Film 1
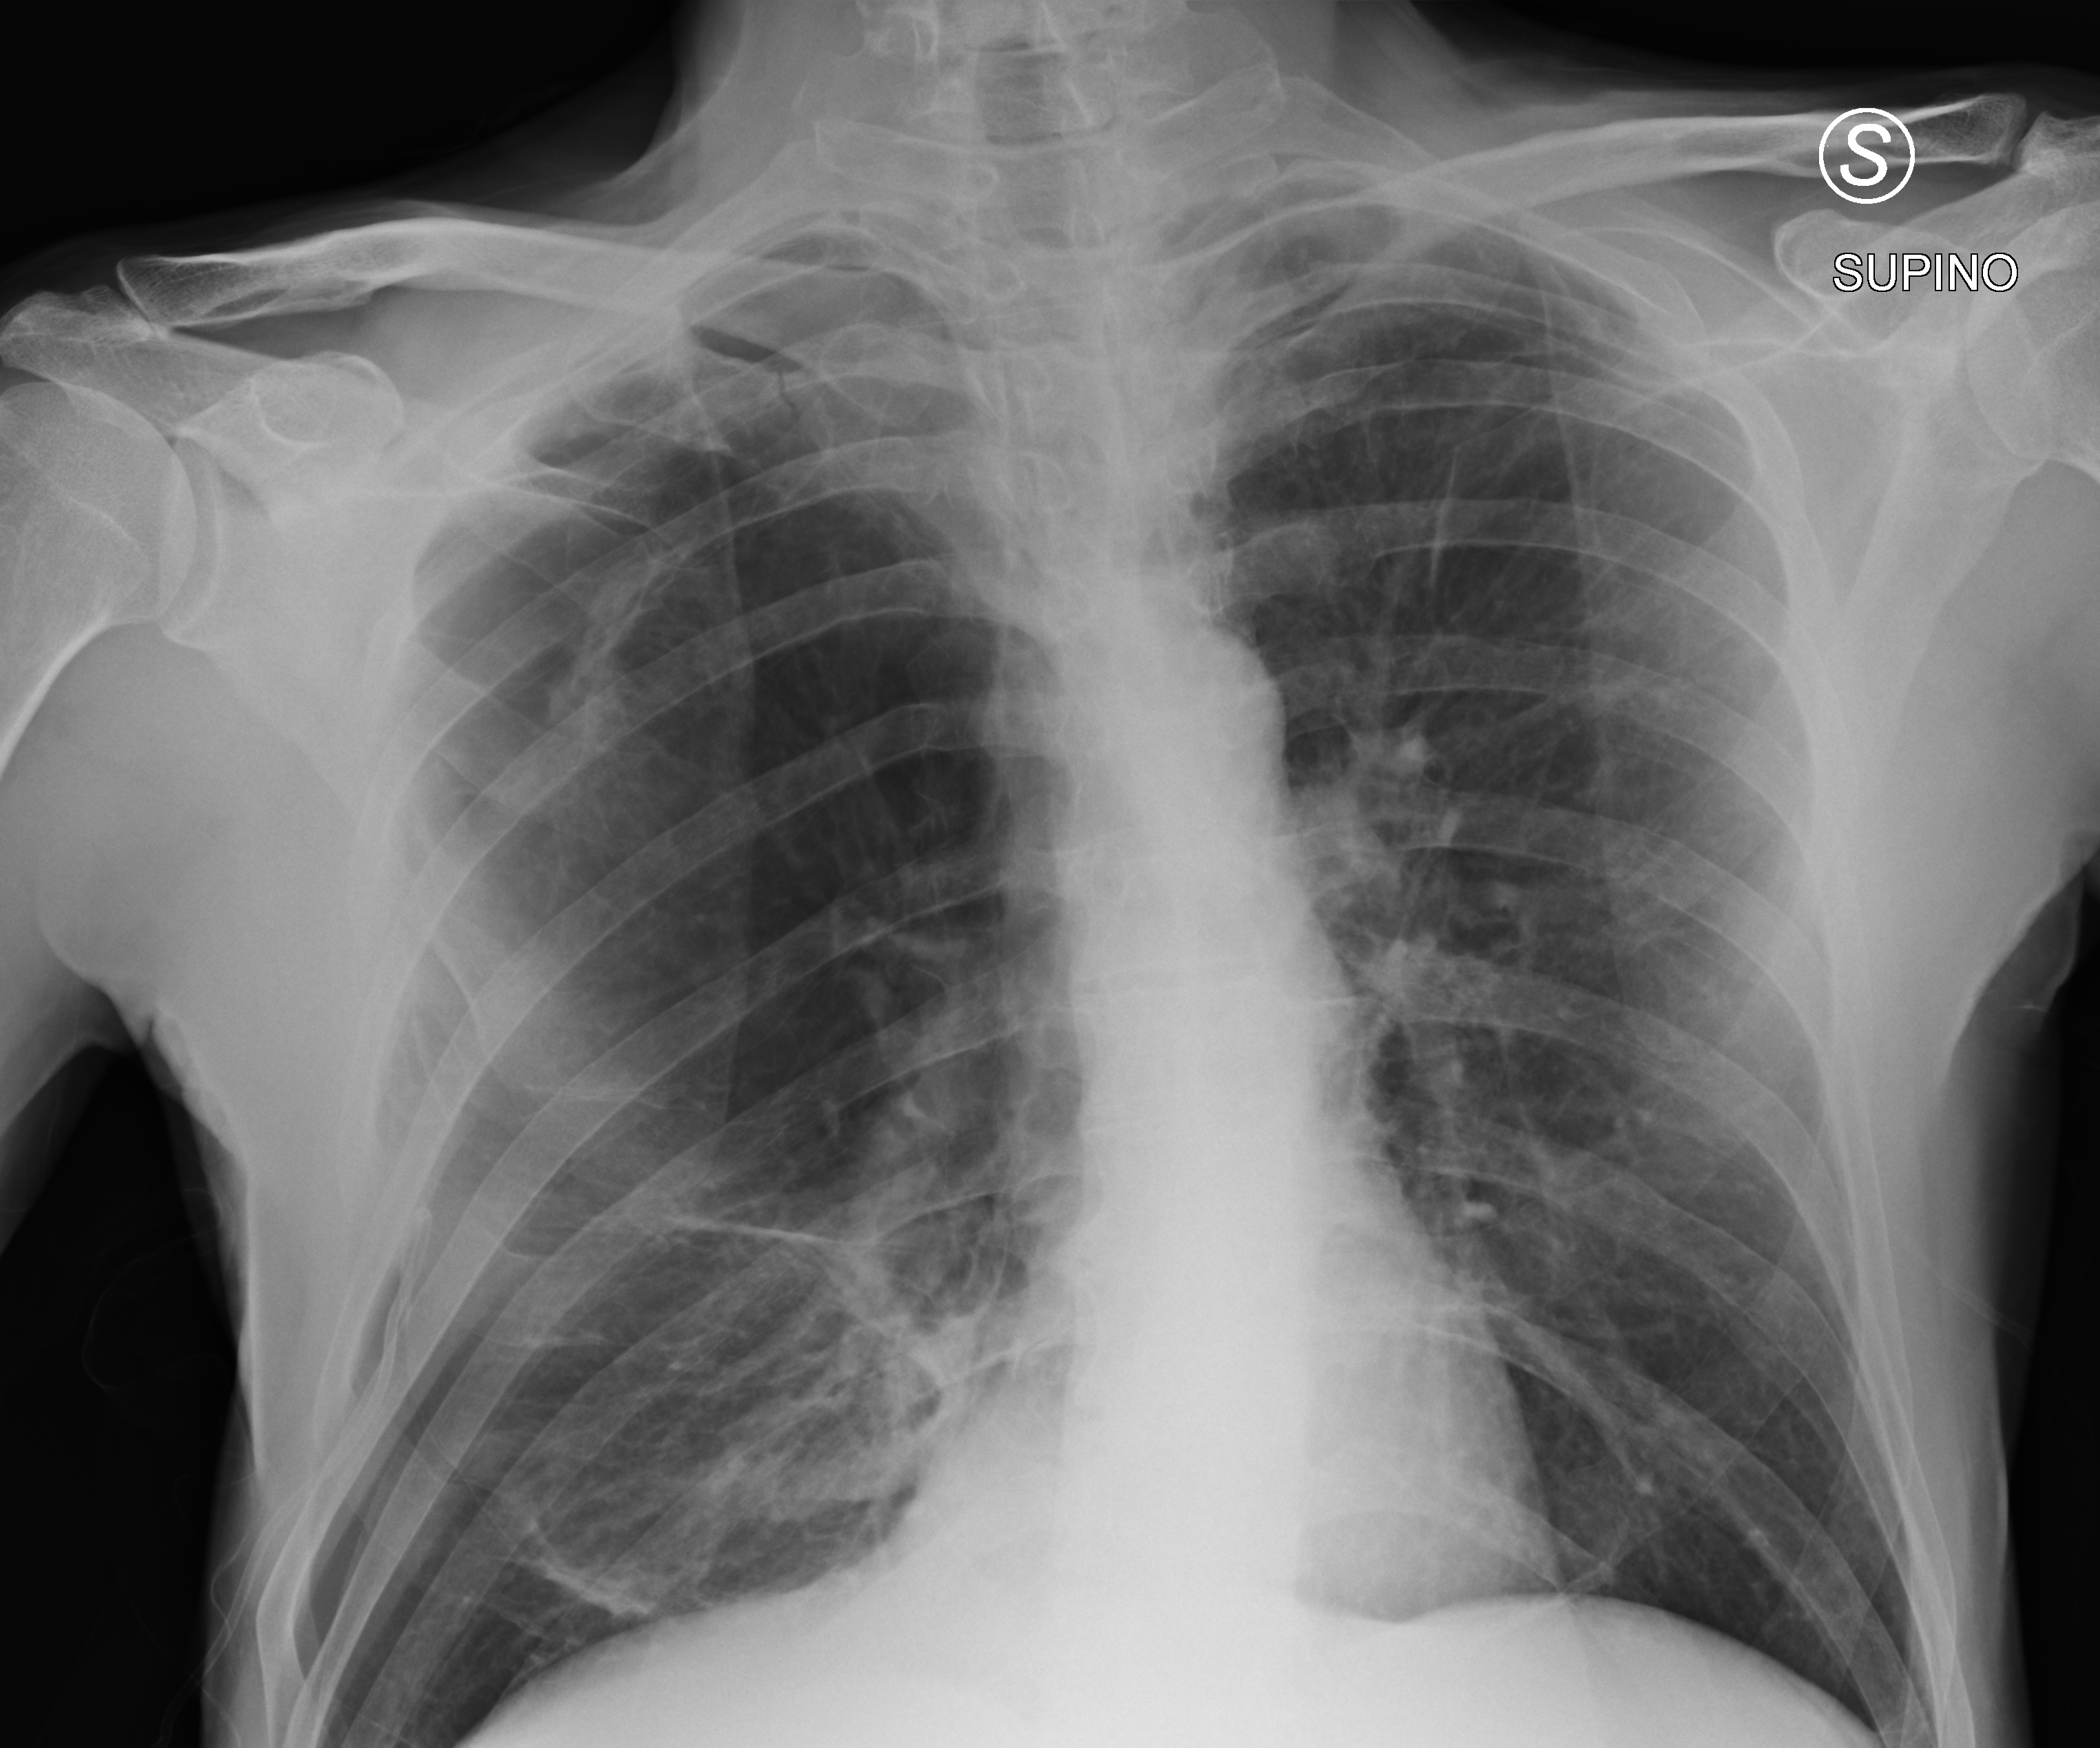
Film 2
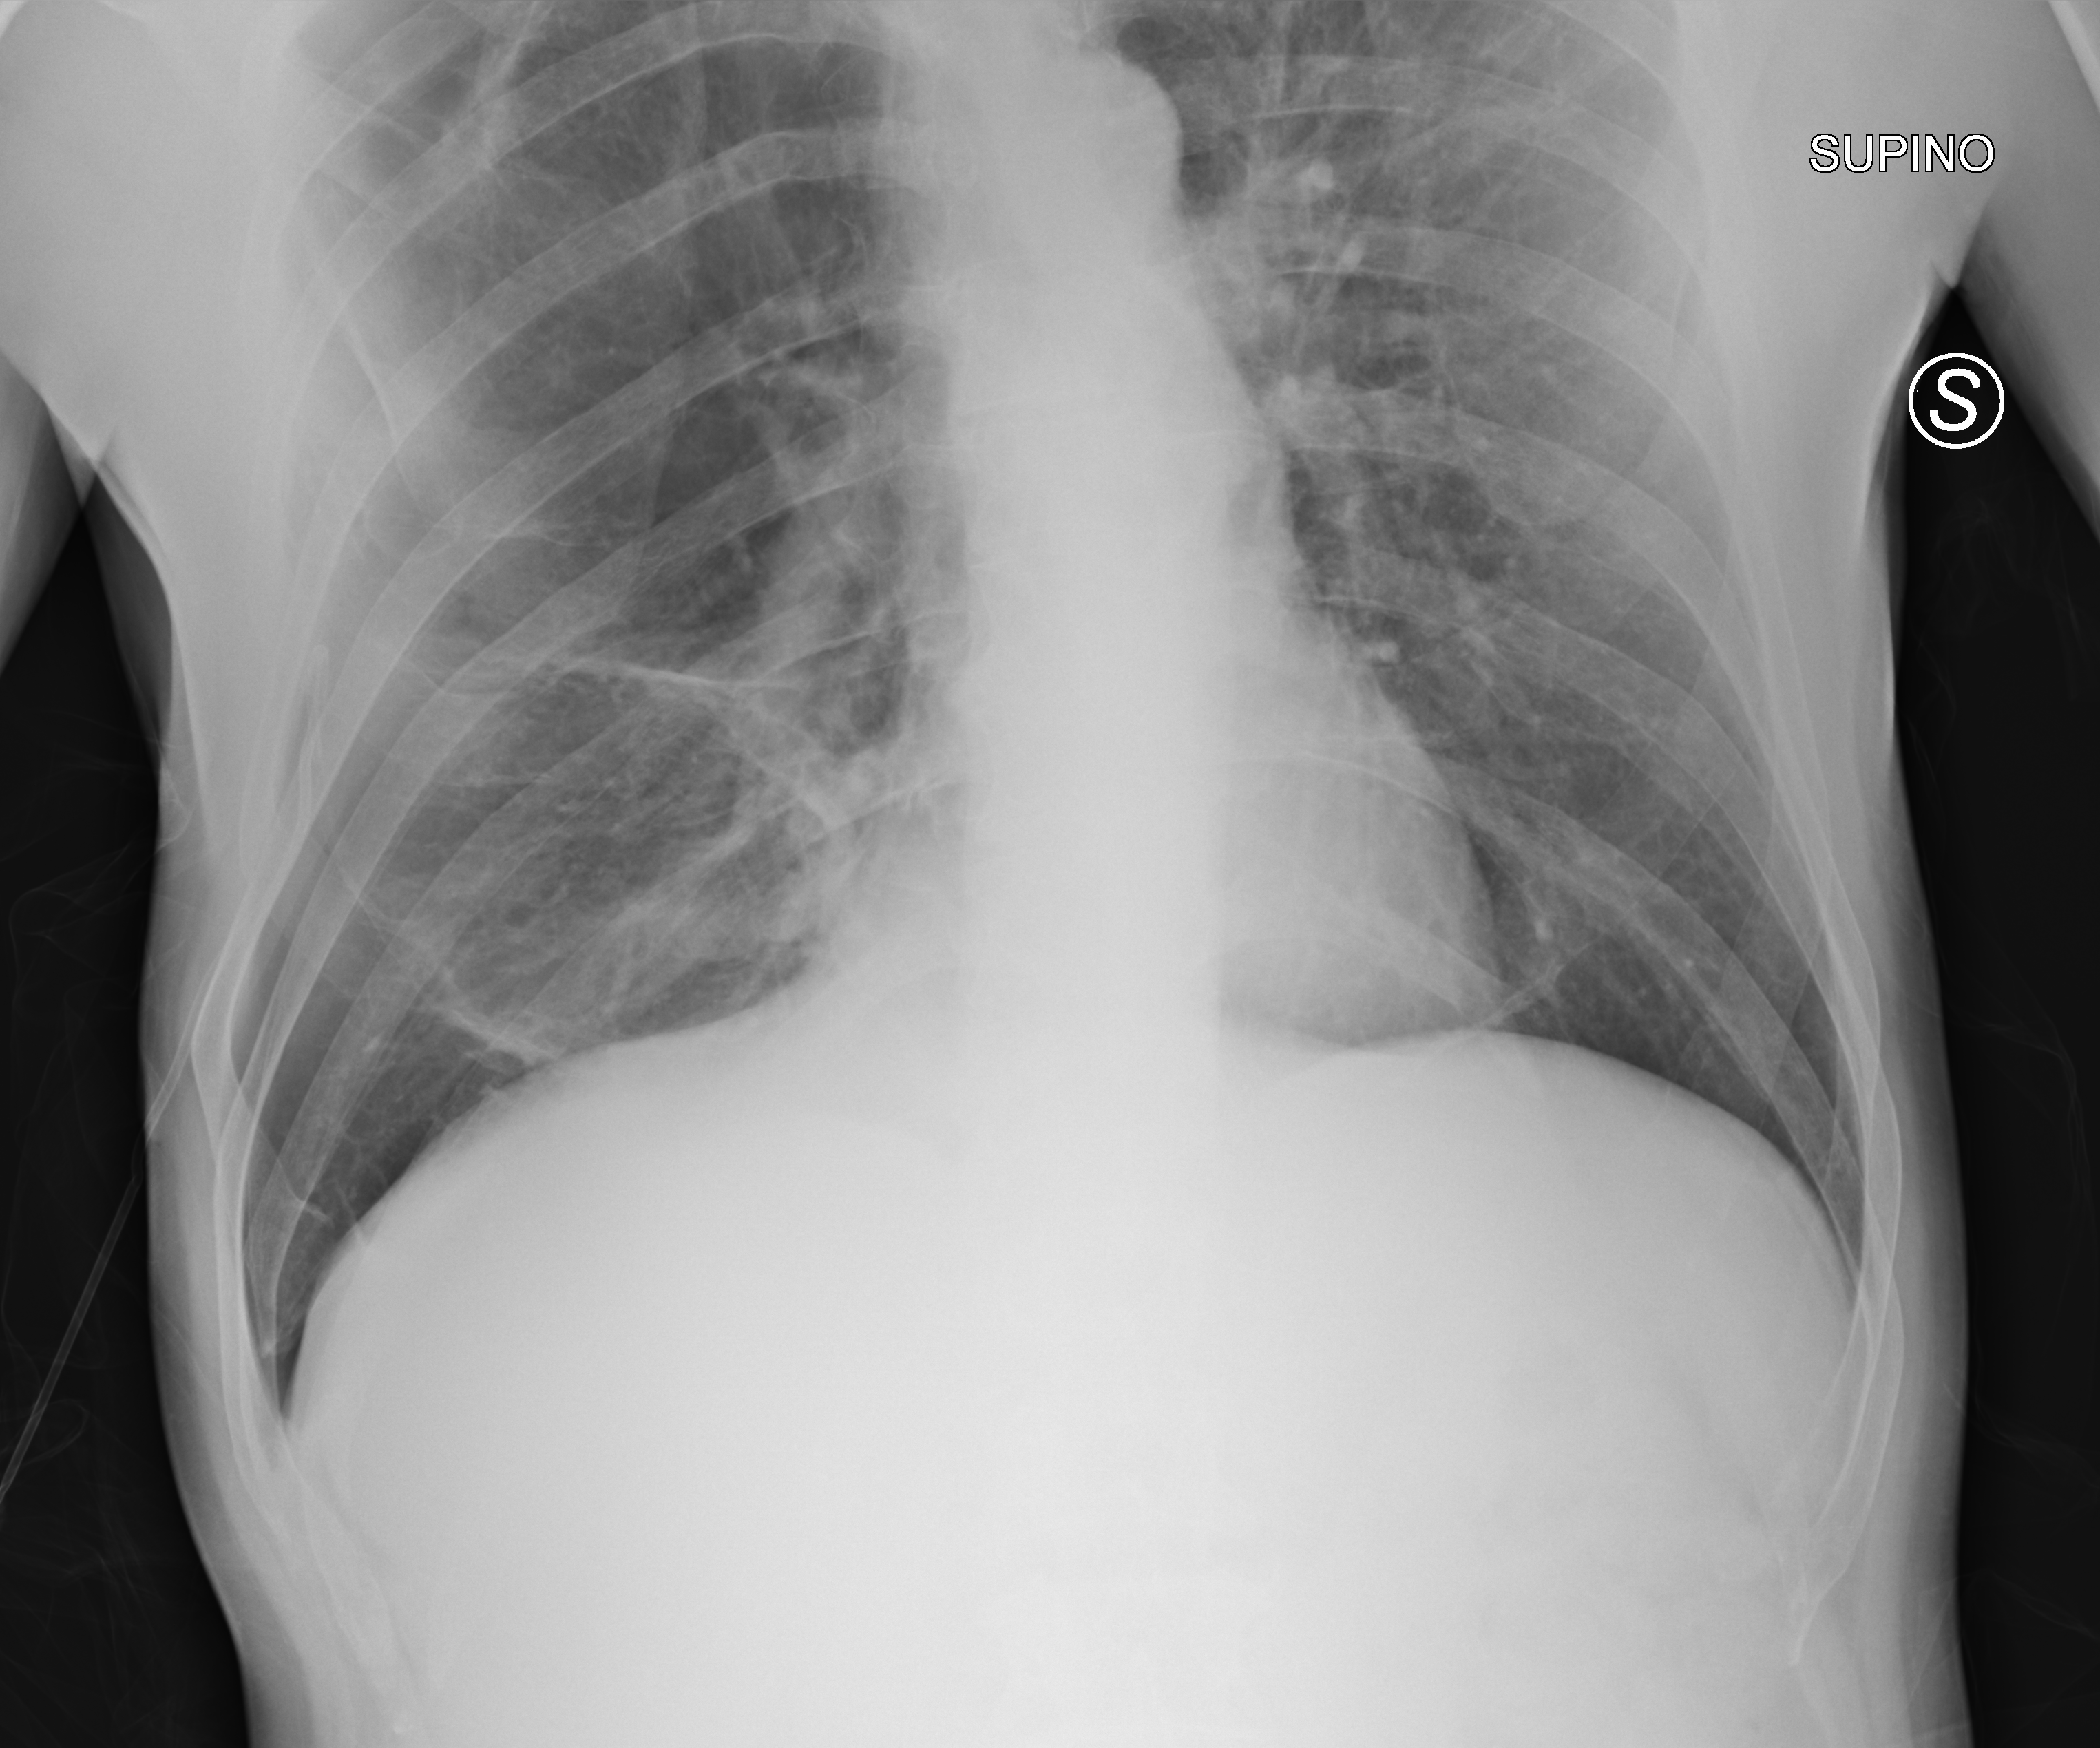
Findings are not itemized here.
Examination: chest radiography. Views: AP (Film 1), AP (Film 2).
The nasopharyngeal swab was negative for SARS-CoV-2.
At least one radiological finding was recorded.